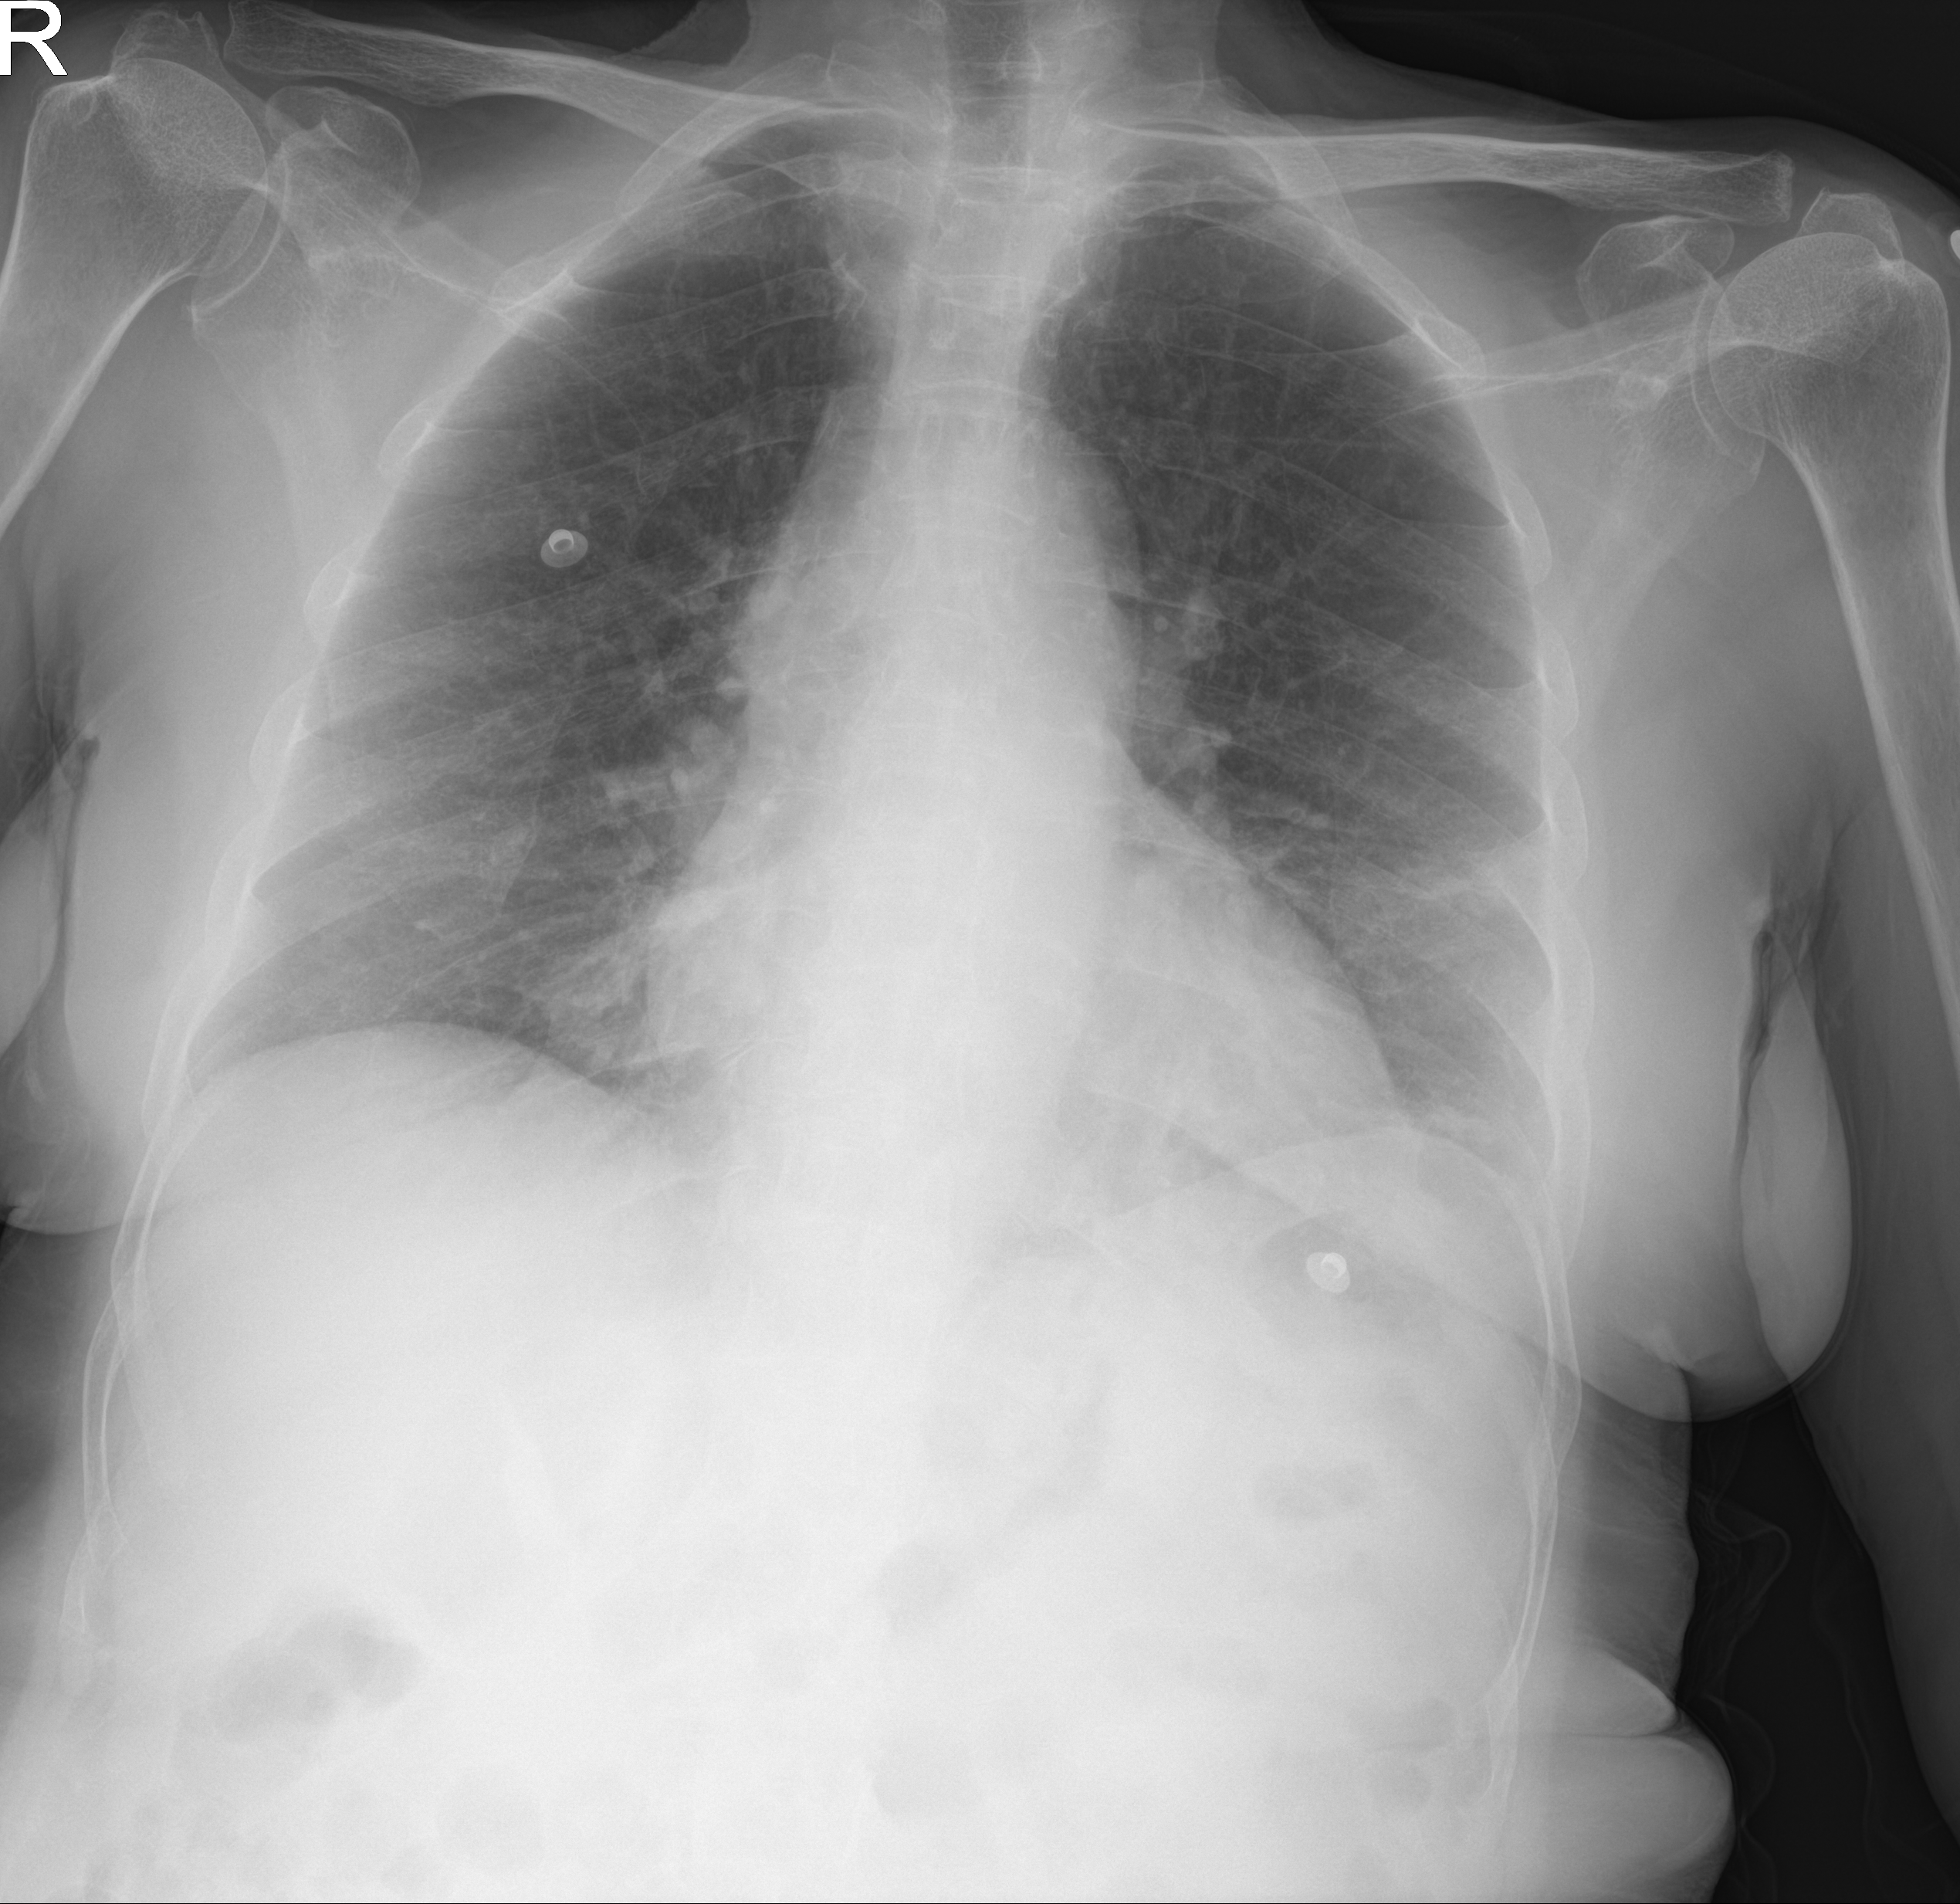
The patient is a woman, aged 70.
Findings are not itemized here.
CXR, anteroposterior (AP).
LABORATORY (SARS-CoV-2, nasopharyngeal swab):
Positive.